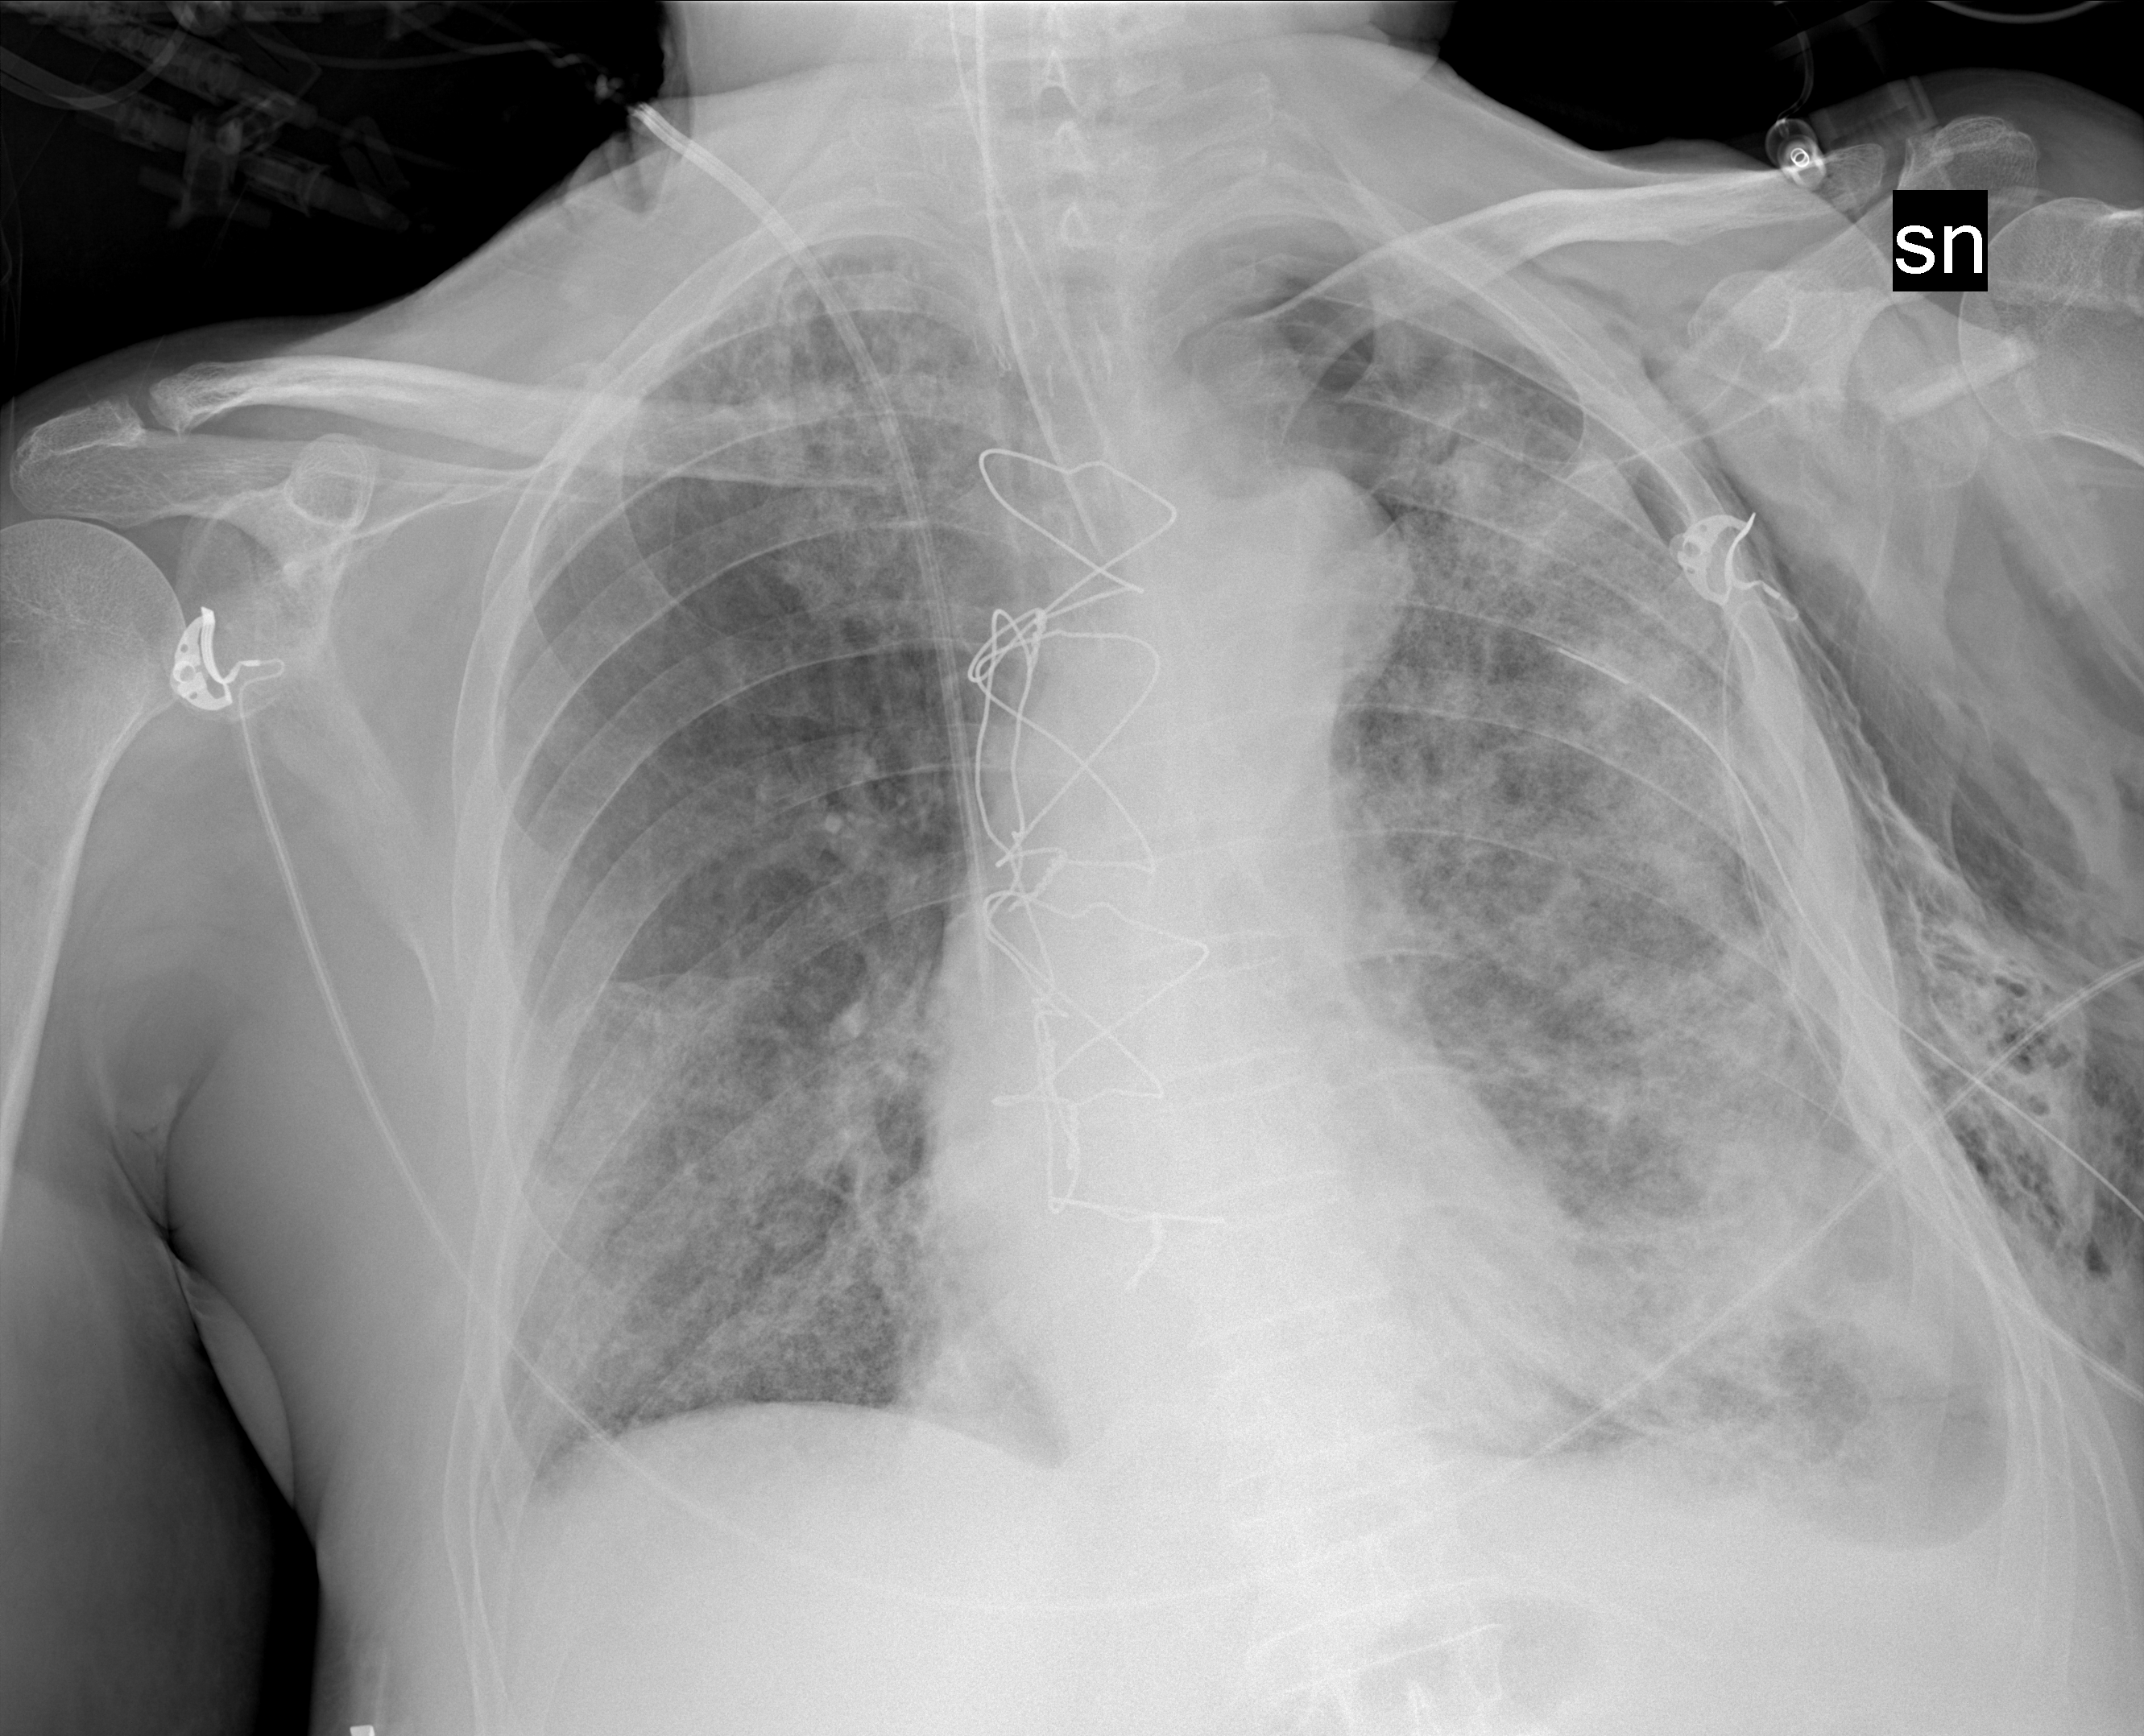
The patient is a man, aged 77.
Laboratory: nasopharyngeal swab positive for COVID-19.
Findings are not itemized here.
CXR, AP.
Radiologists classed the examination as showing a radiological finding.